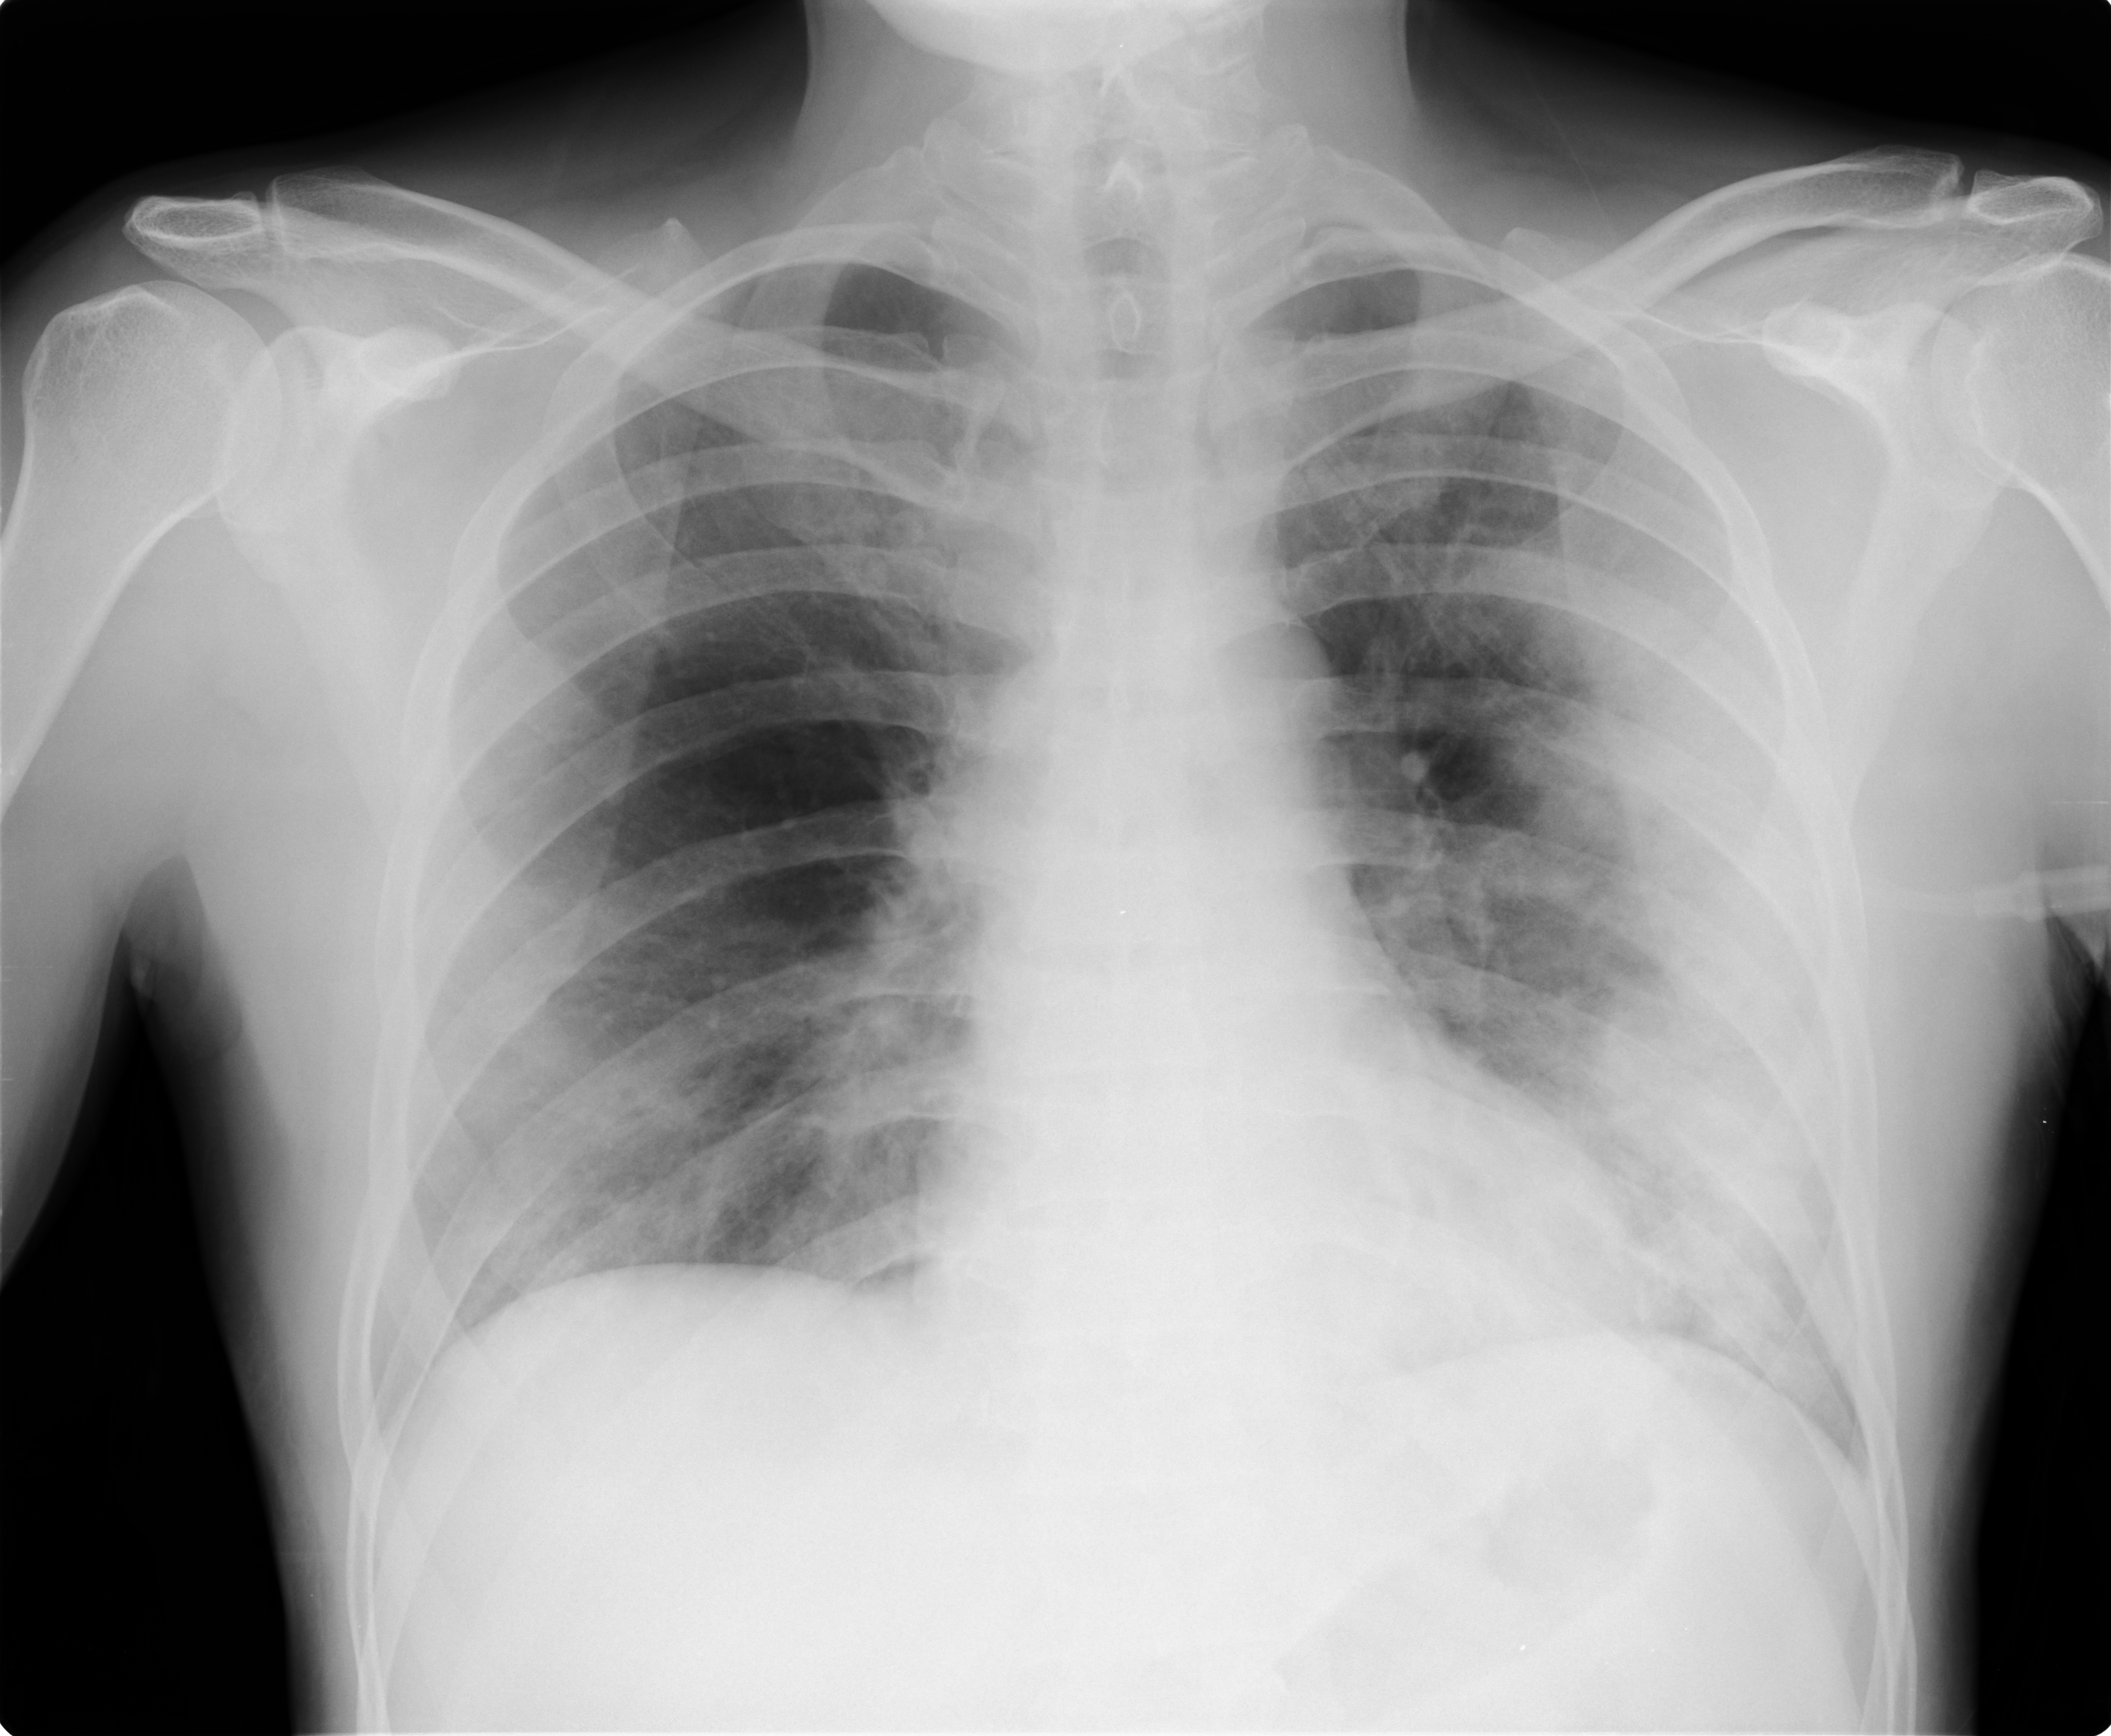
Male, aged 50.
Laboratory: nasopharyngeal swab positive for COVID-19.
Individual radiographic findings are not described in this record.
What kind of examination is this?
Chest X-ray.
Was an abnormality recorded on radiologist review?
Yes. A radiological abnormality was recorded on review by radiologists.